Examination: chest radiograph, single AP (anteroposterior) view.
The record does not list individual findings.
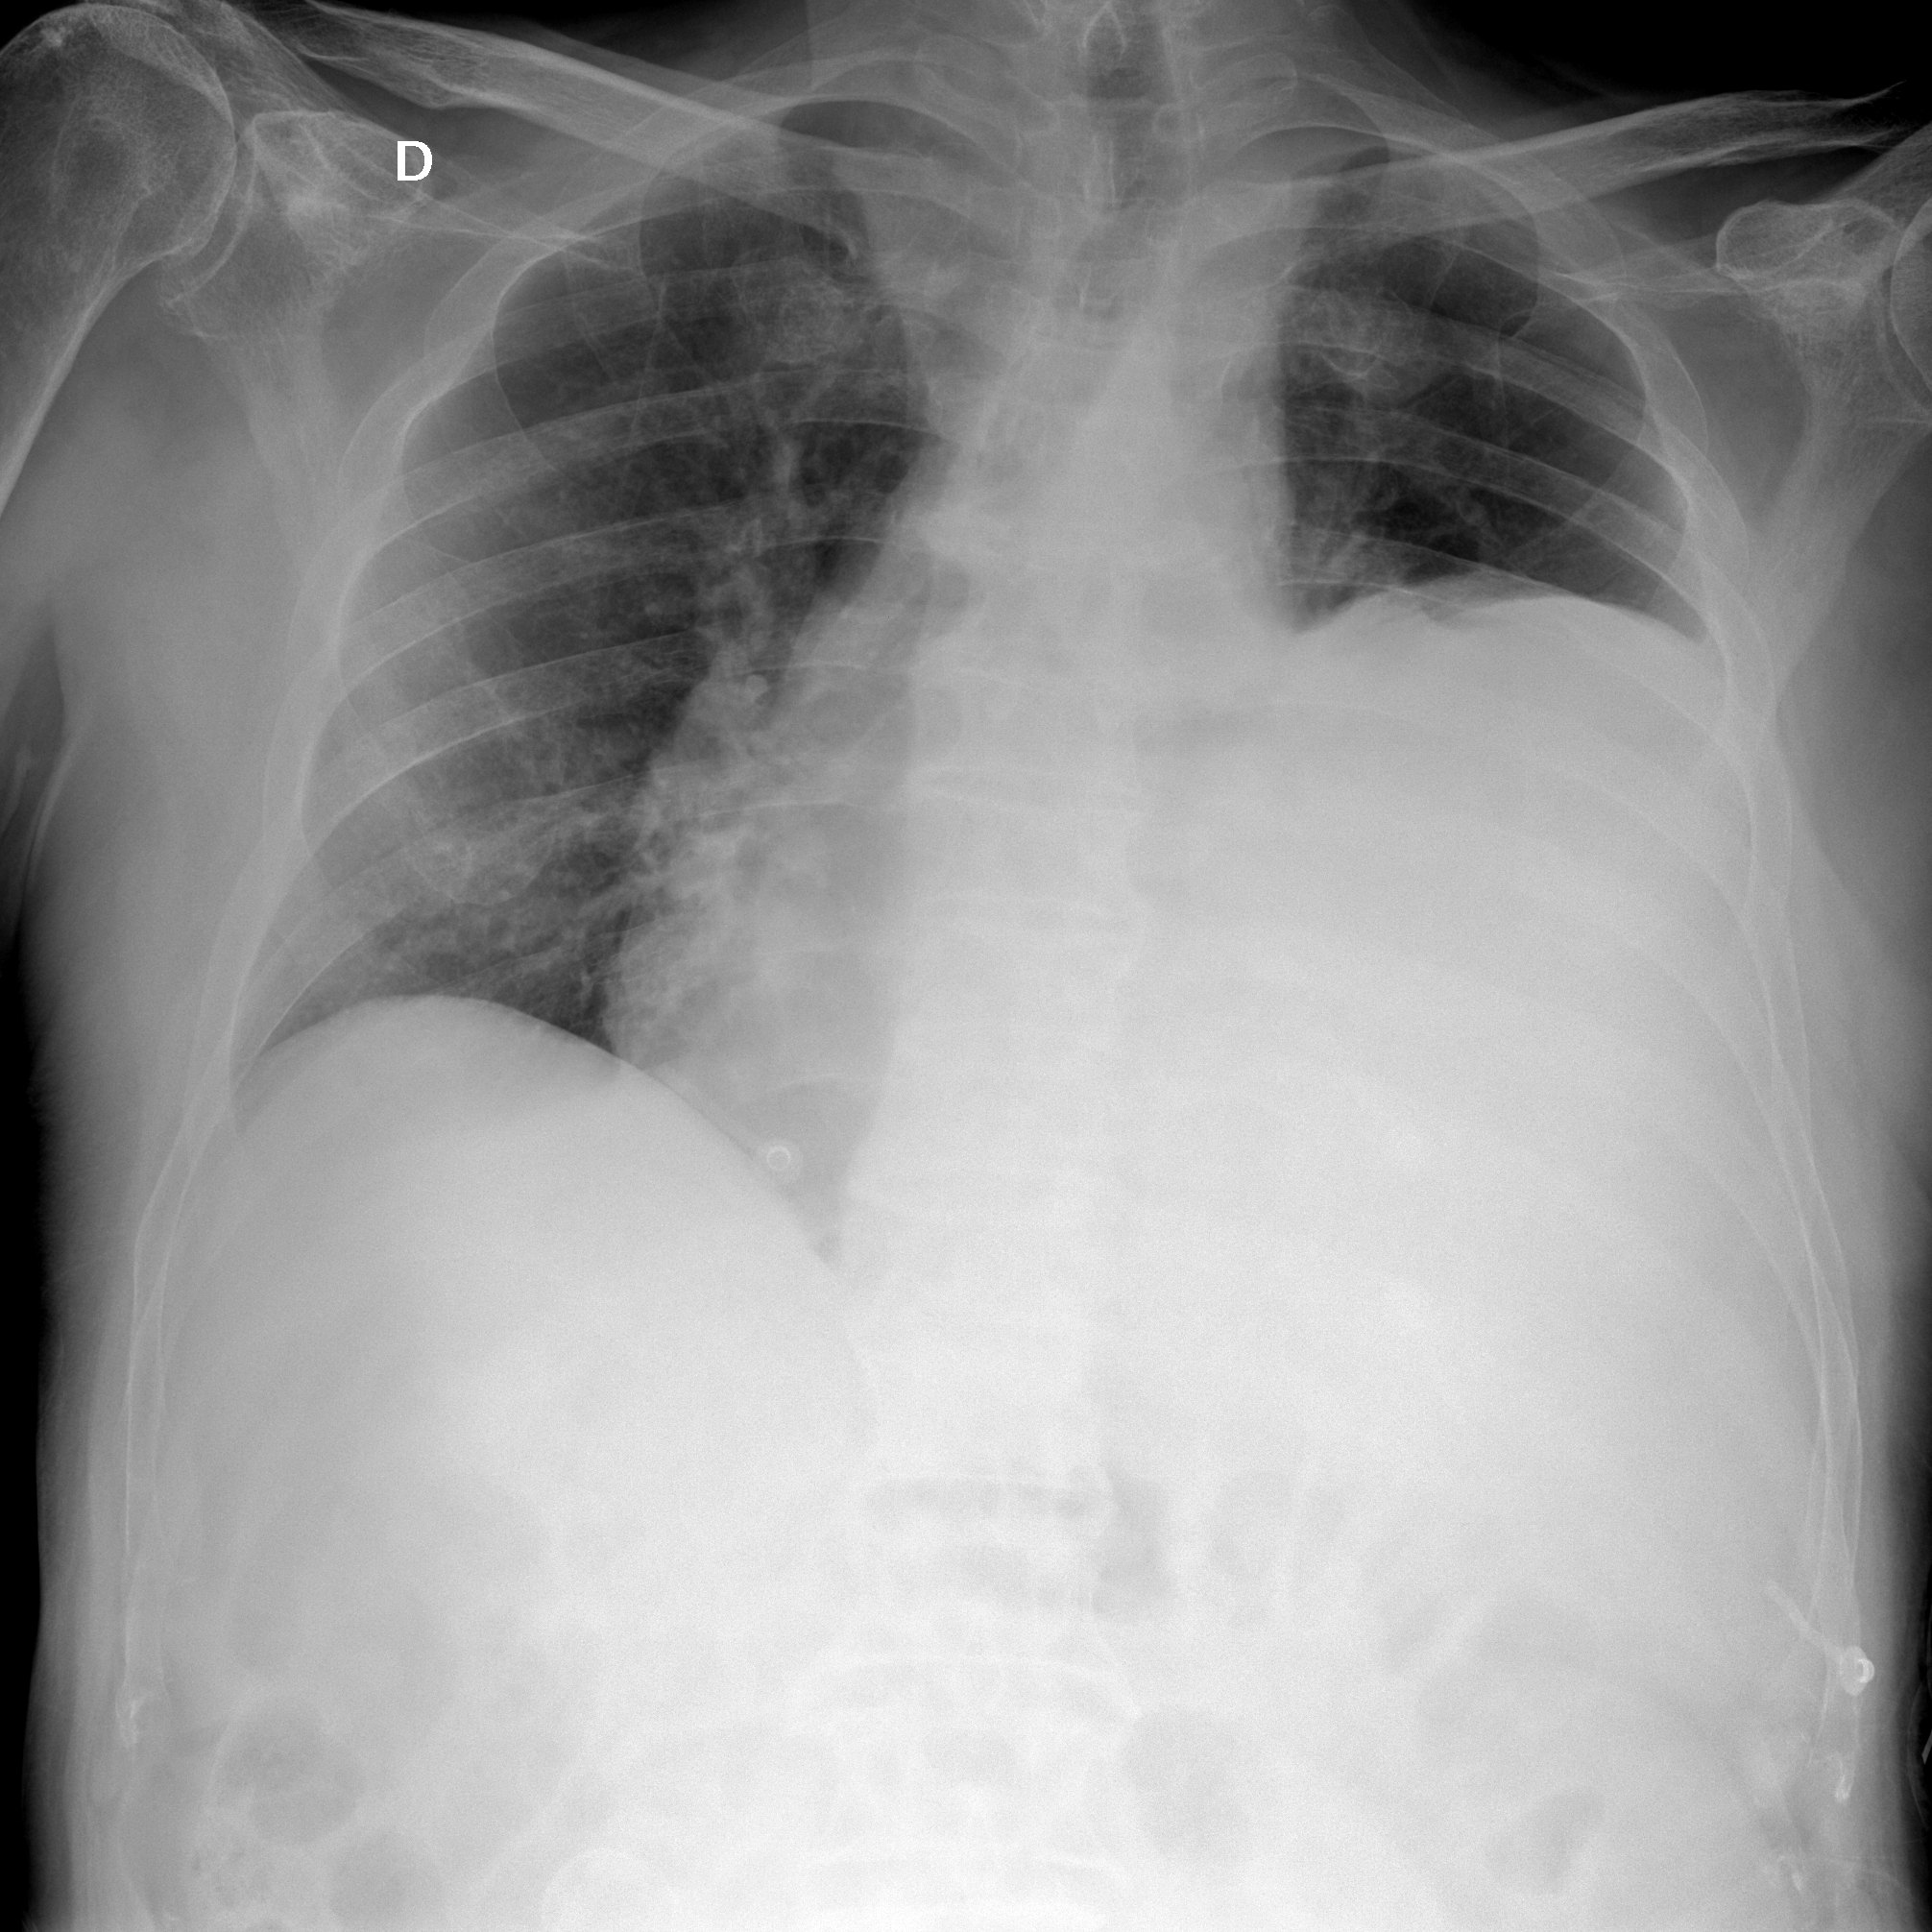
The nasopharyngeal swab was negative for SARS-CoV-2.
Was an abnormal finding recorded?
Yes. A radiological abnormality was recorded.